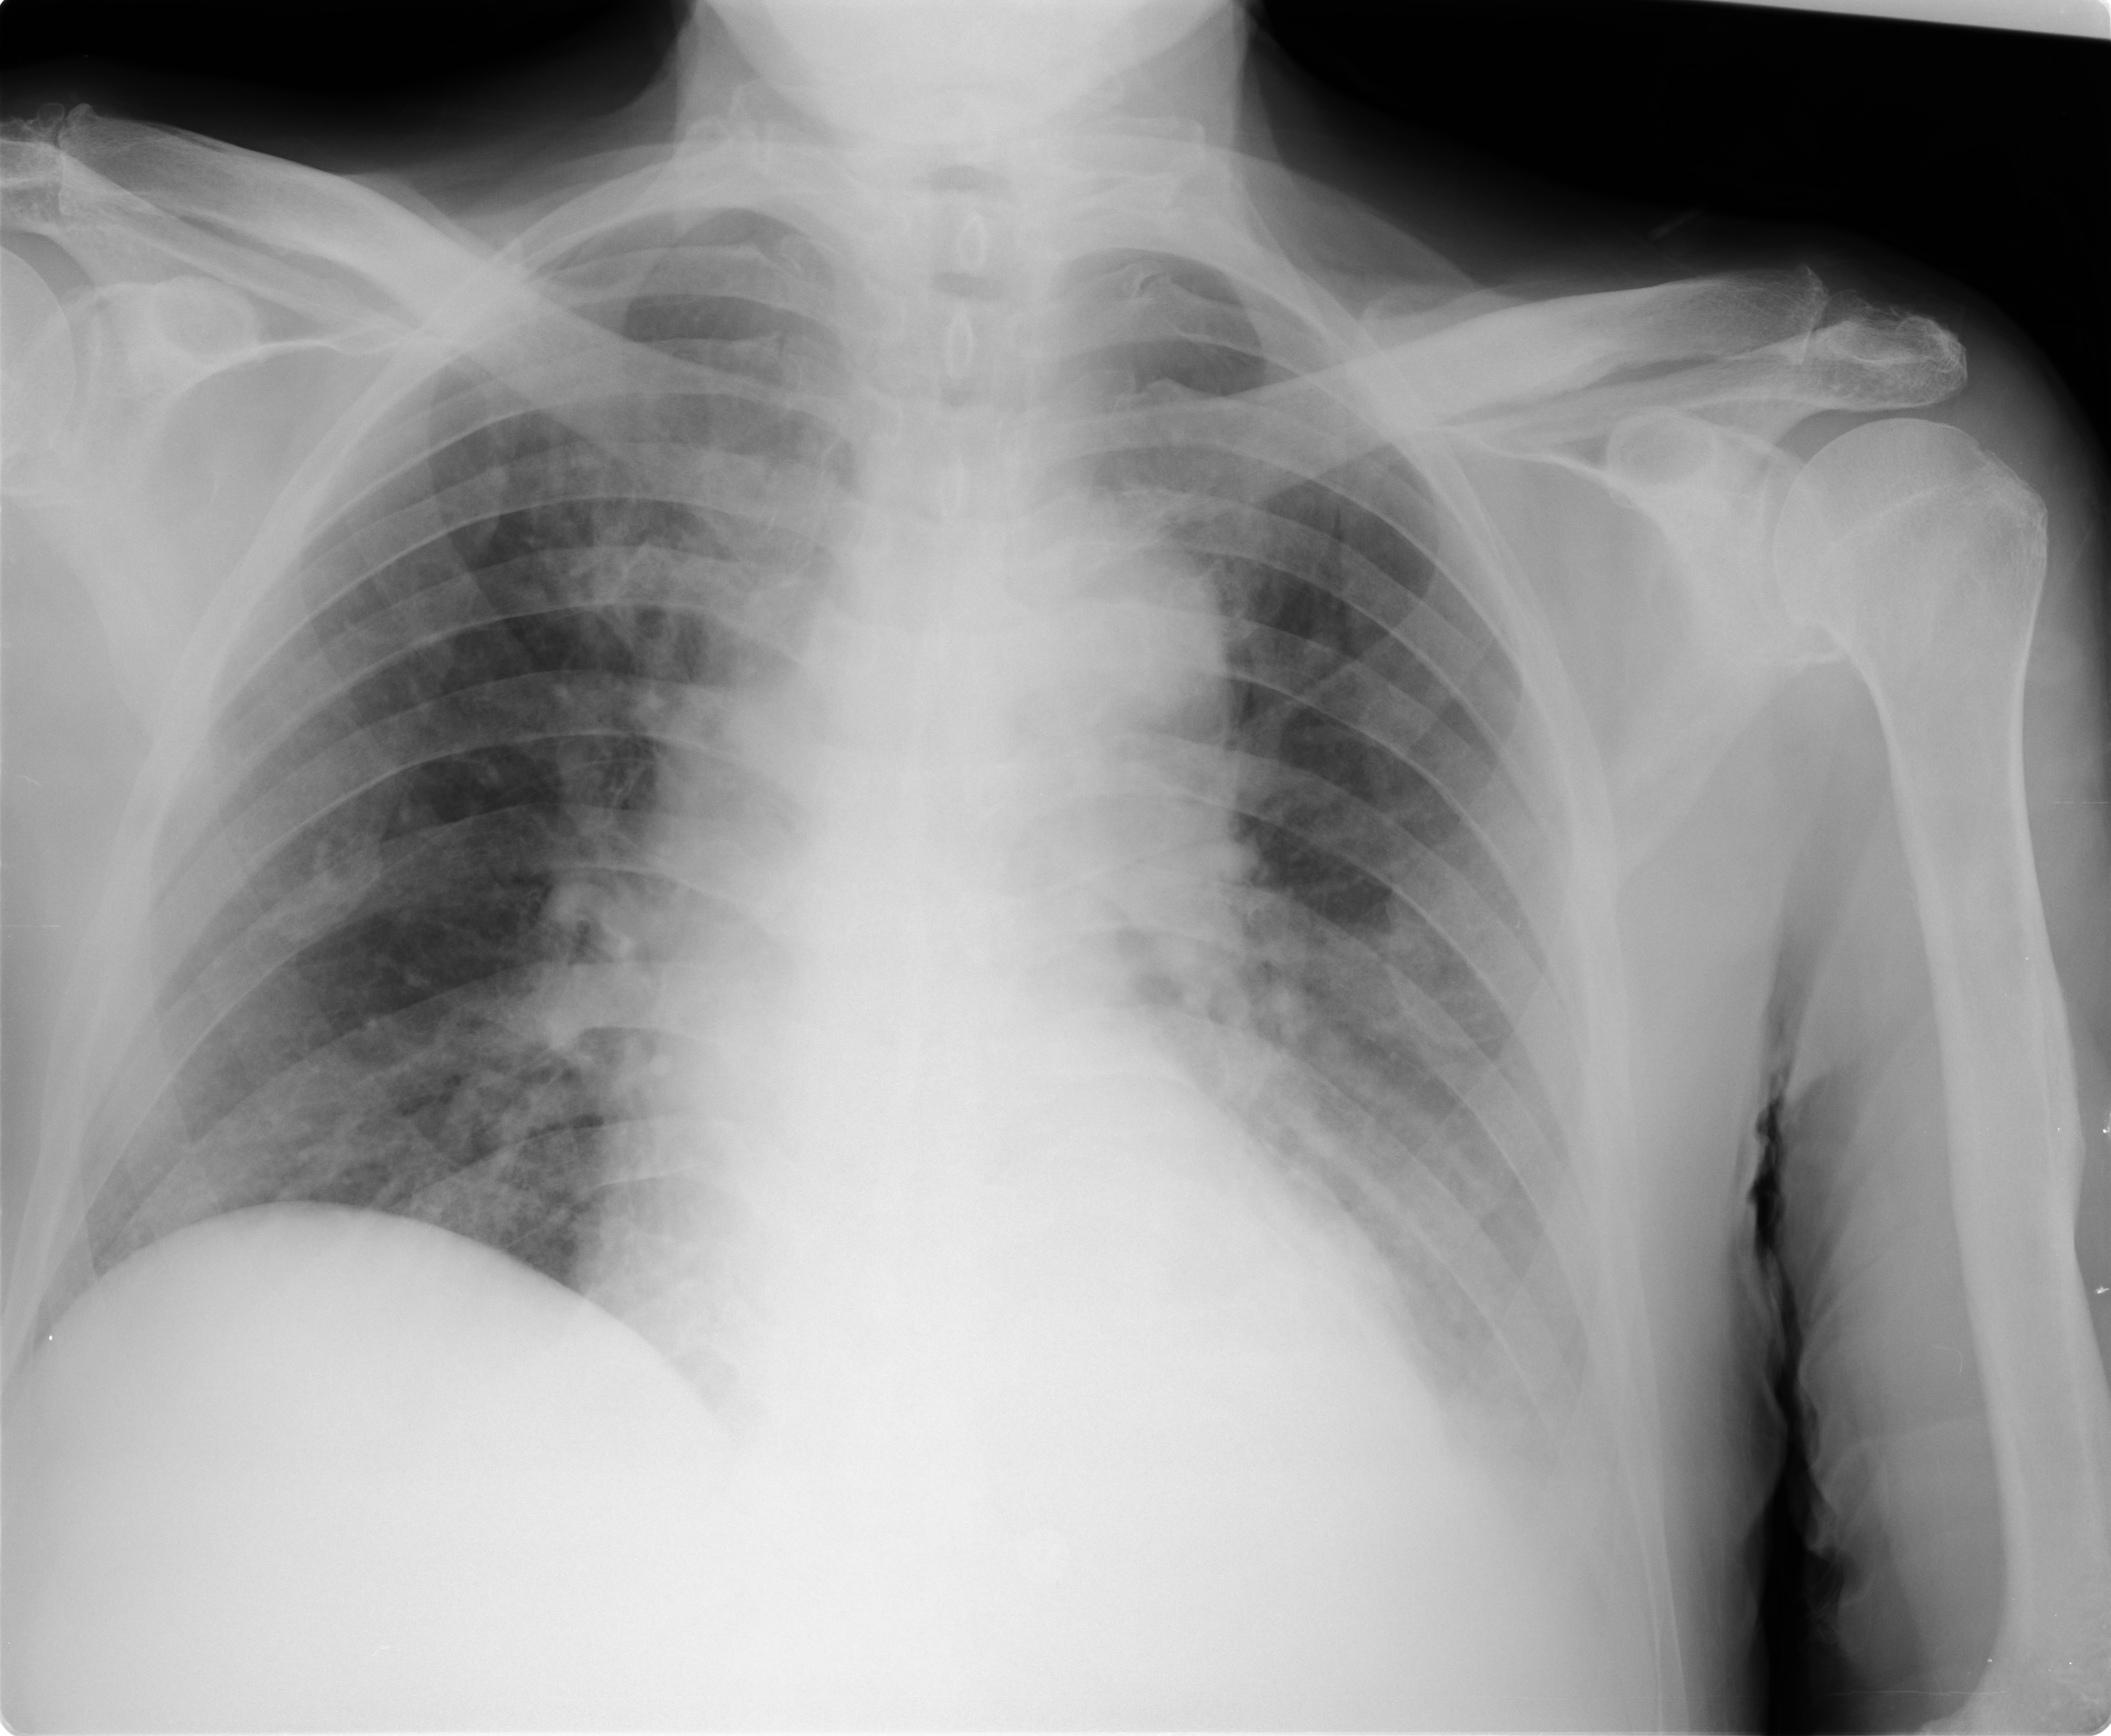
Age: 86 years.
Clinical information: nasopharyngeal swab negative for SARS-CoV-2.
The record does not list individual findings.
Examination: chest radiograph
Sex: male
Radiologist review: abnormal finding present